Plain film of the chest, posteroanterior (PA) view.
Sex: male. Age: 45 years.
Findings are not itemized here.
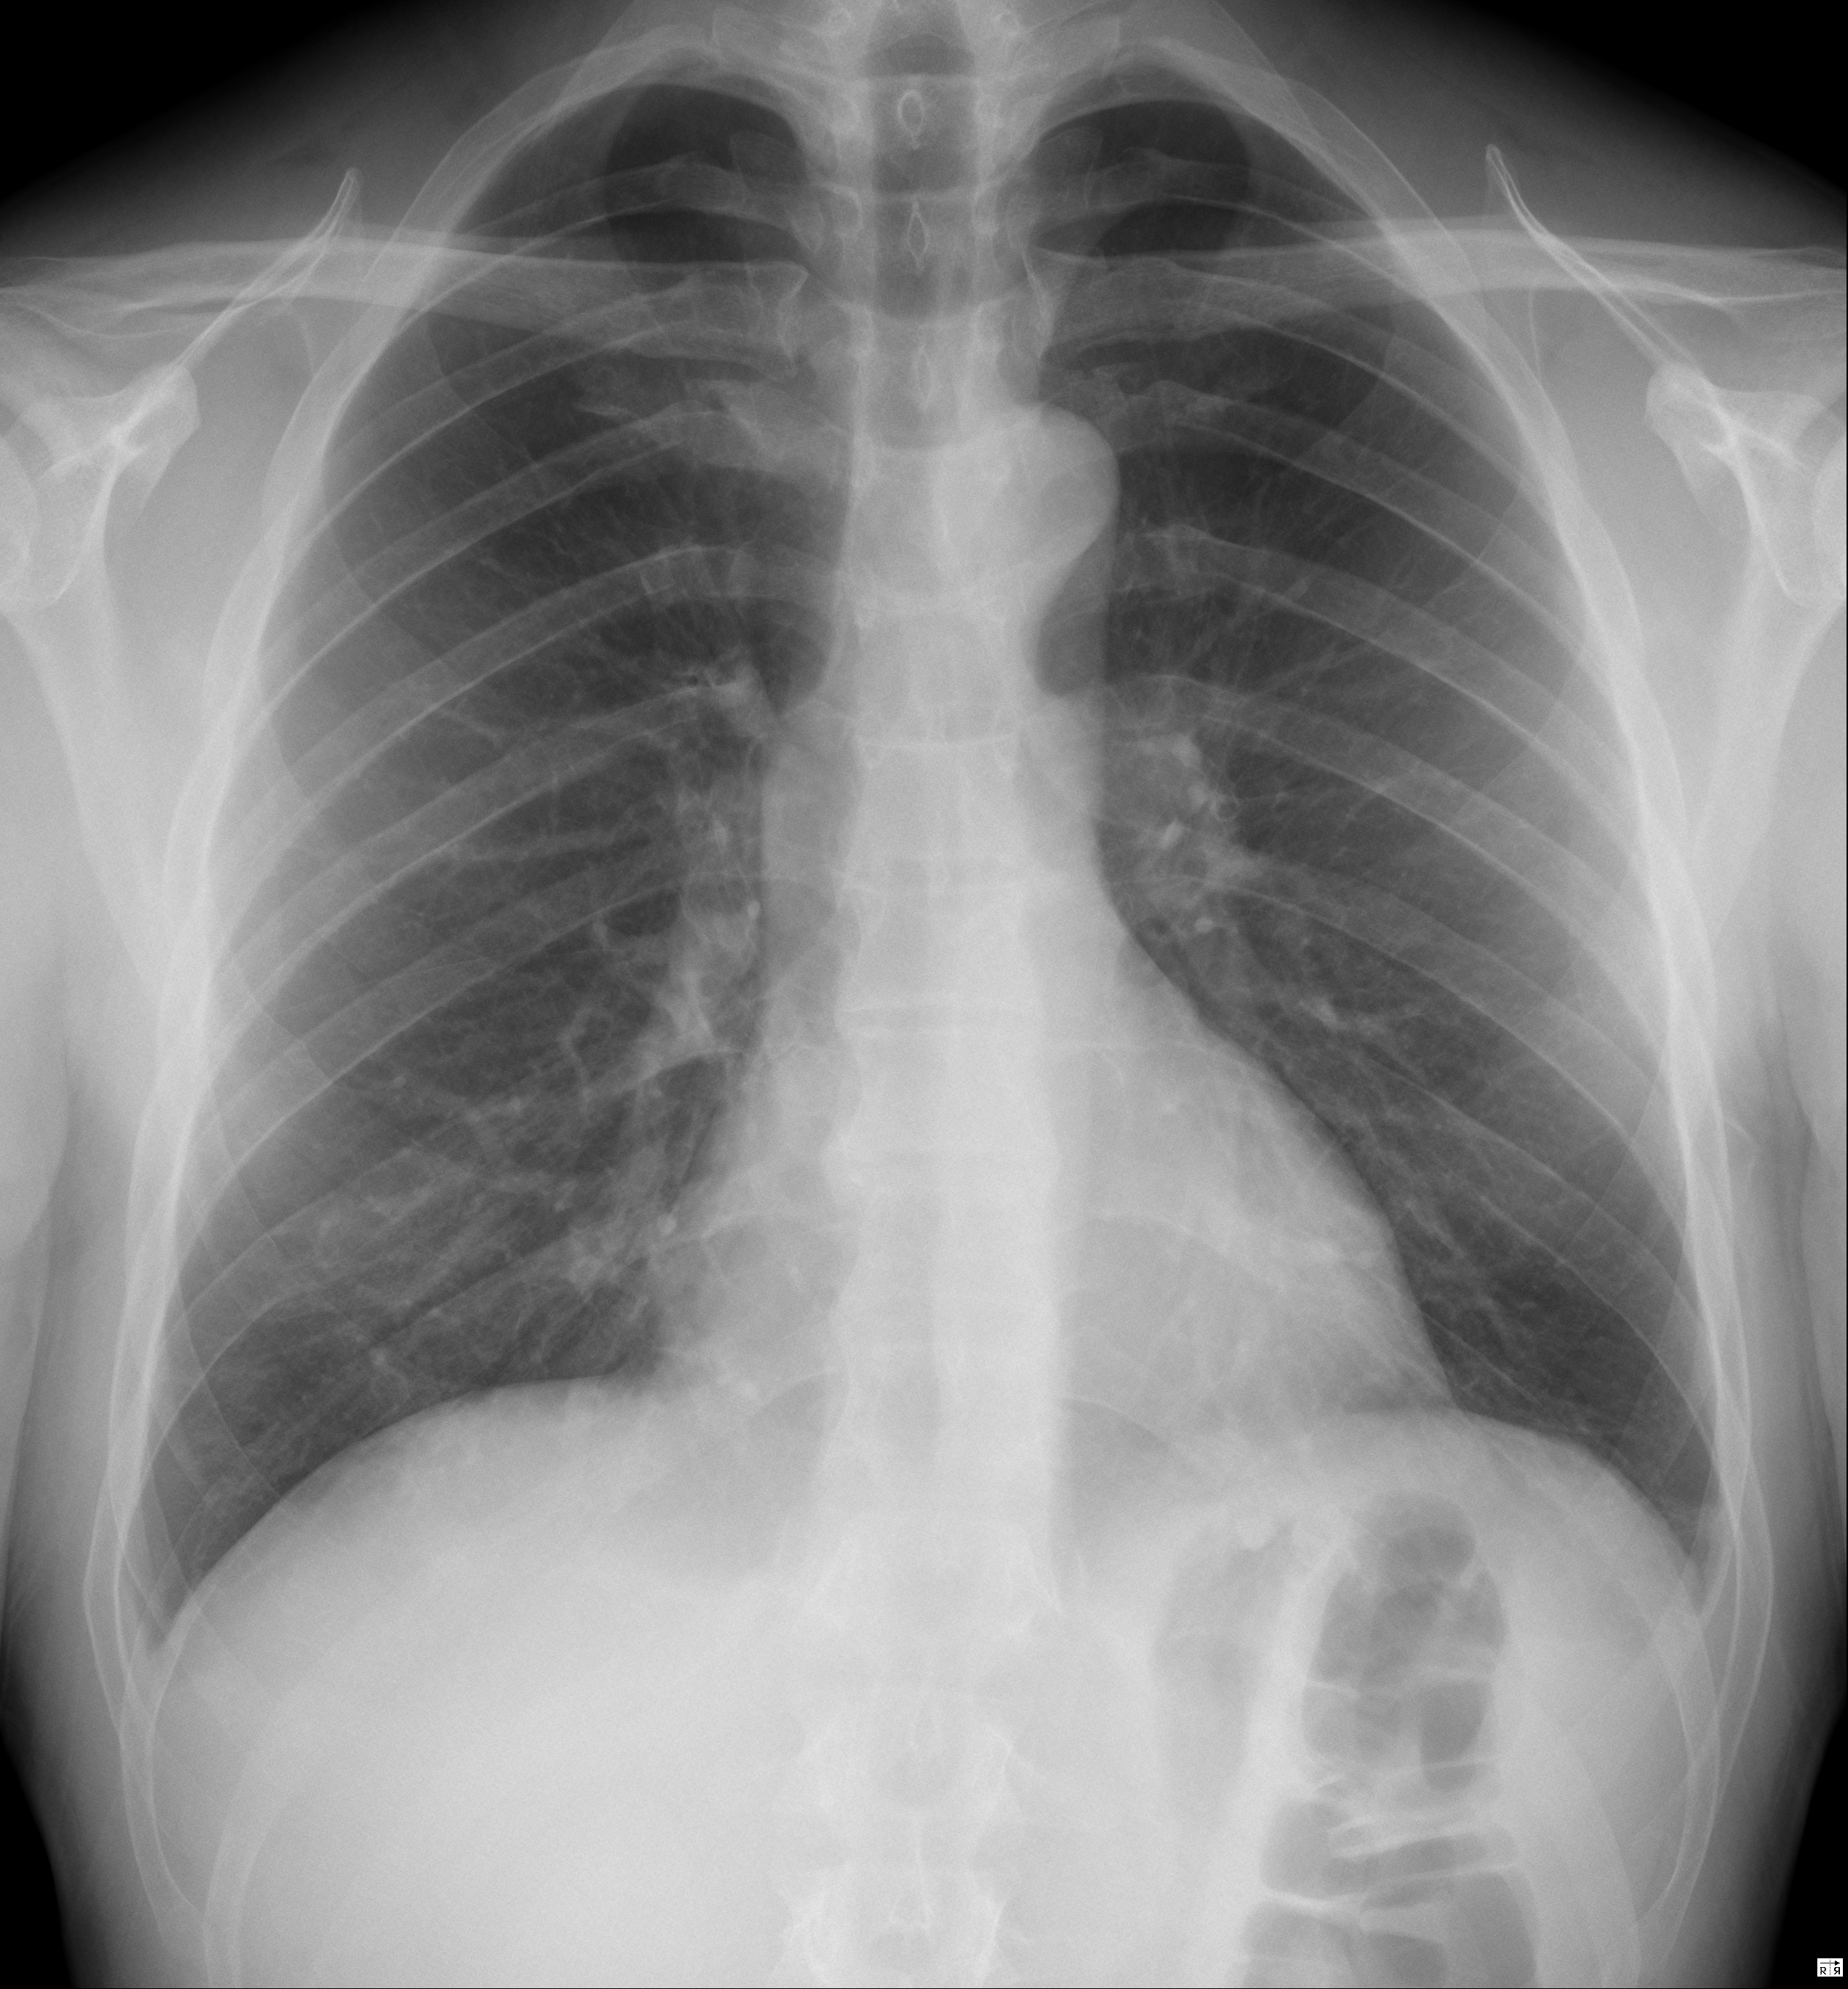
A nasopharyngeal swab confirmed SARS-CoV-2 infection in this patient.